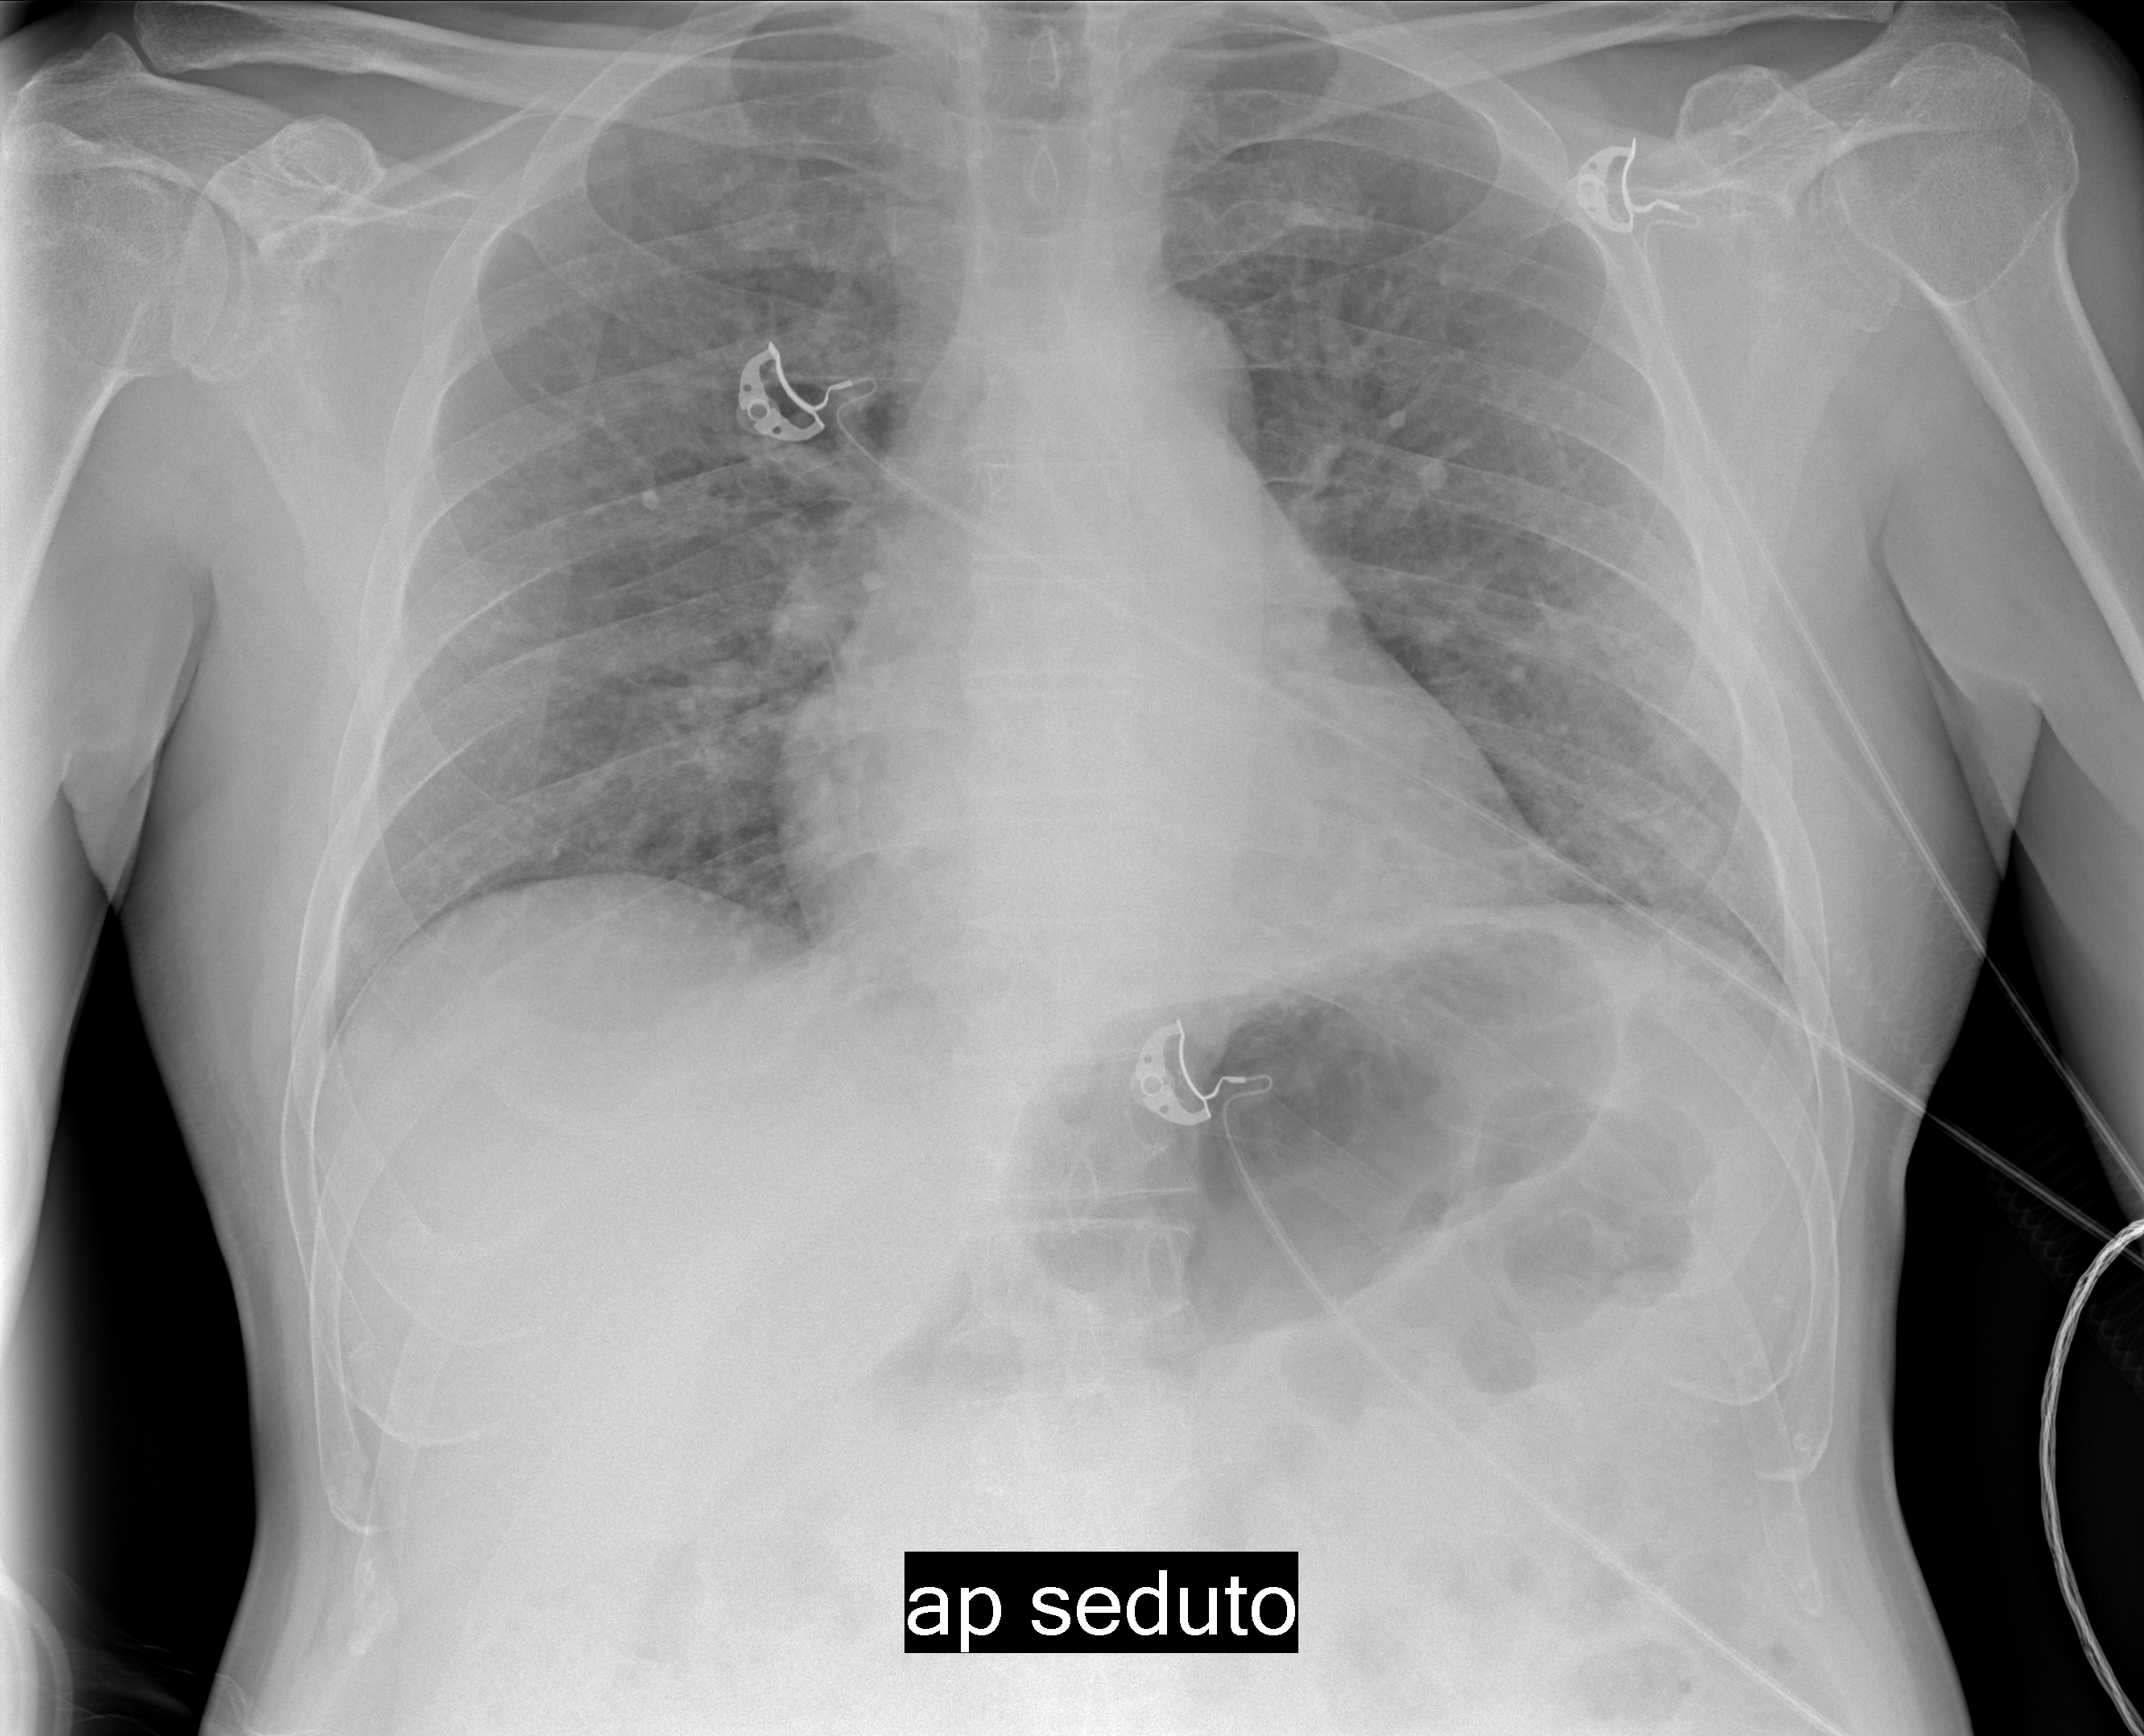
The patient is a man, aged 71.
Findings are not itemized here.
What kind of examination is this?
Examination: chest radiograph, single AP view.
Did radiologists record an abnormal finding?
Yes. Radiologists recorded an abnormal finding.
The nasopharyngeal swab was positive for SARS-CoV-2.